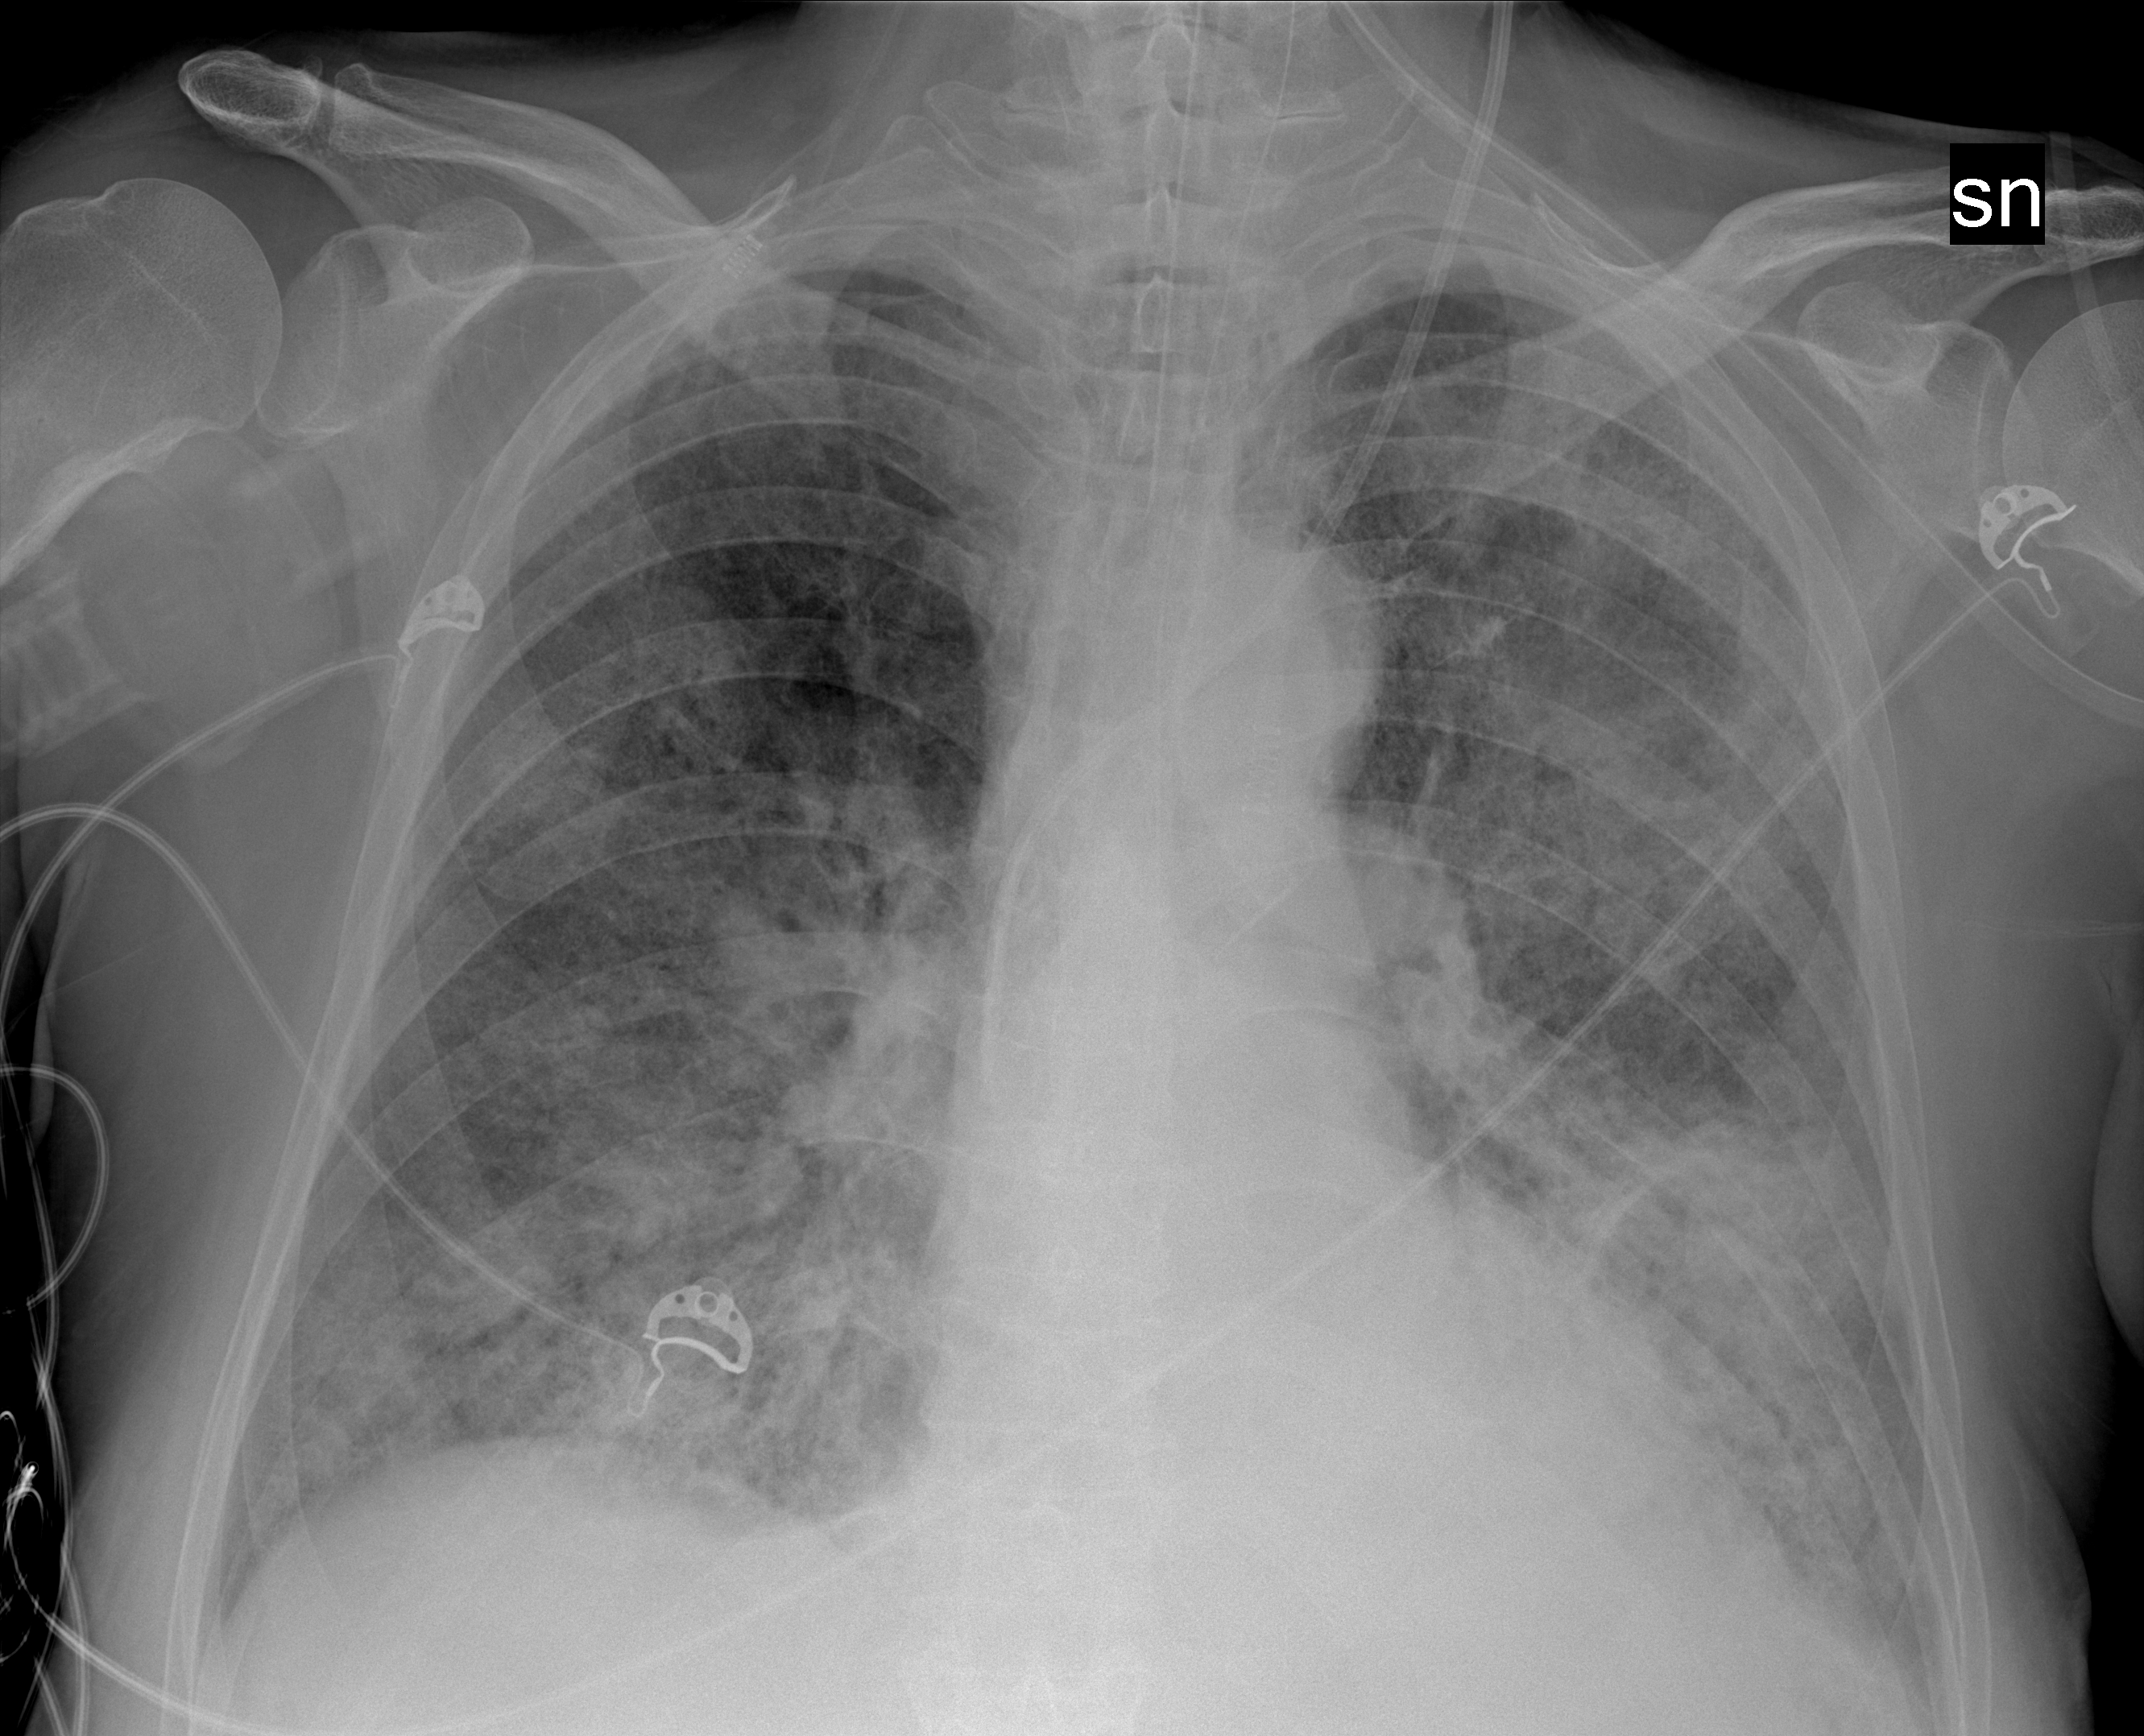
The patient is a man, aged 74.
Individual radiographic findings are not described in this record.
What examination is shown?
Chest radiograph, anteroposterior (AP) view.
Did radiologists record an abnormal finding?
Yes. Radiologists classed the examination as showing a radiological finding.
A nasopharyngeal swab confirmed SARS-CoV-2 infection in this patient.